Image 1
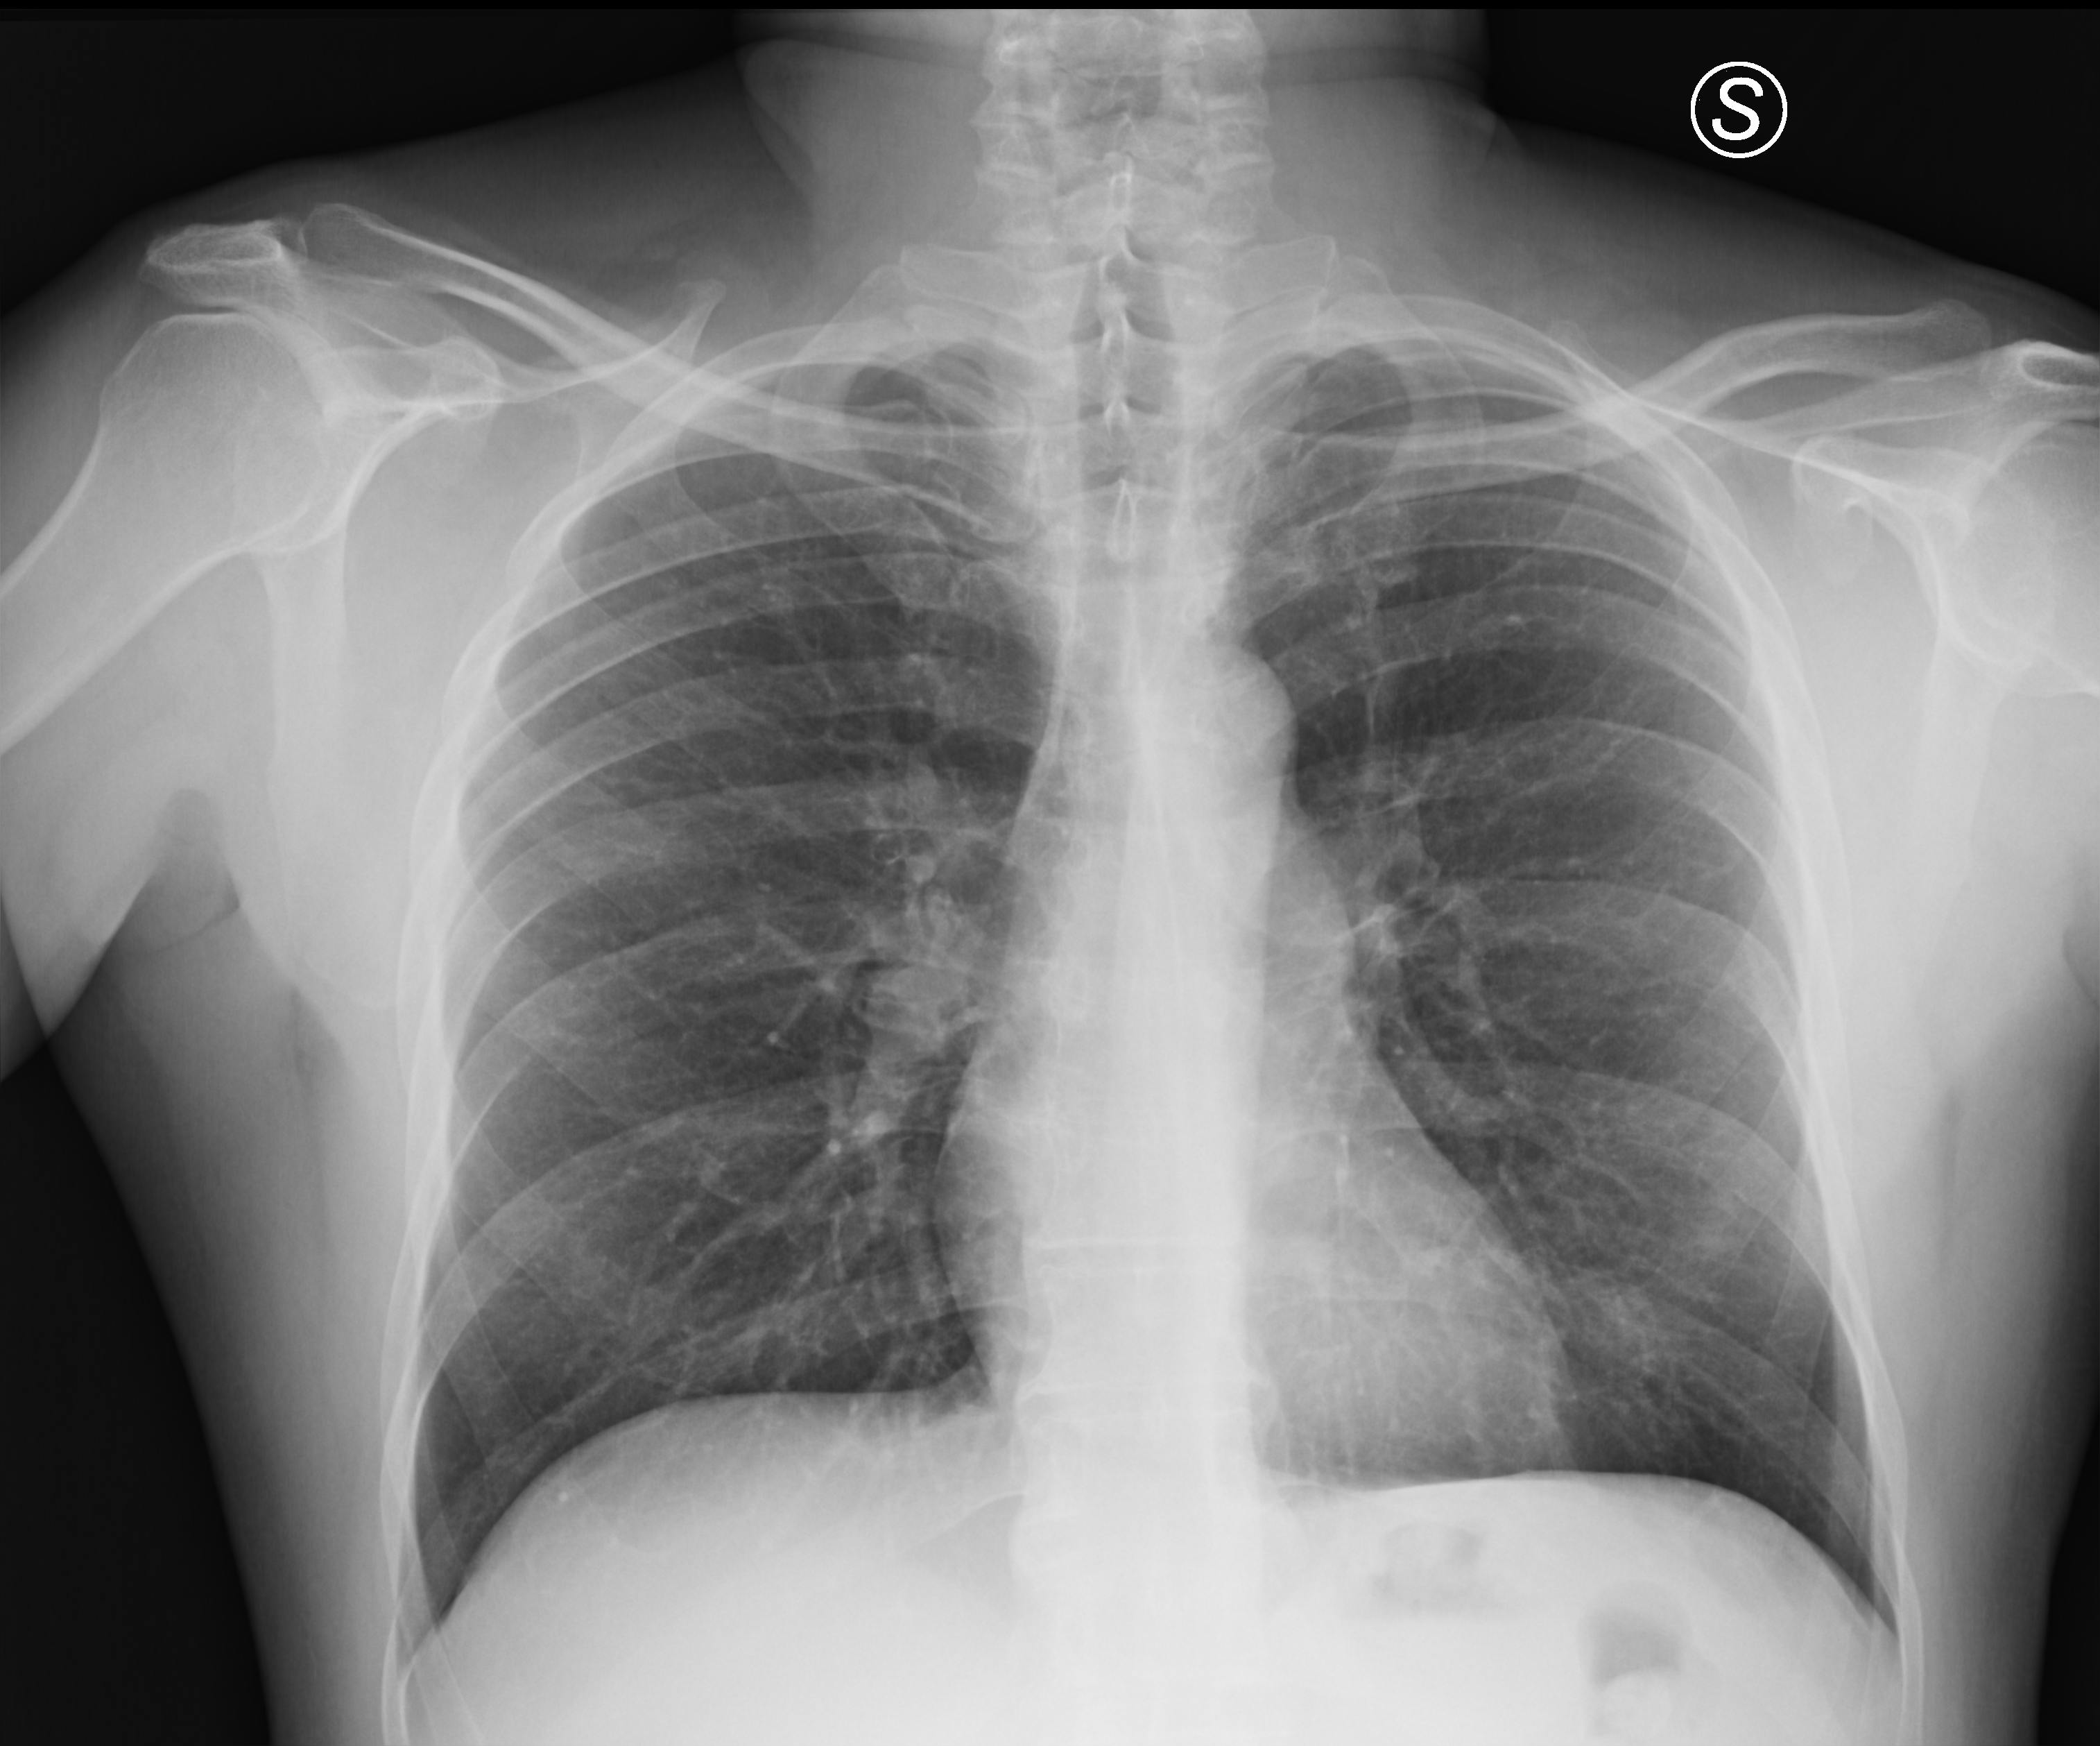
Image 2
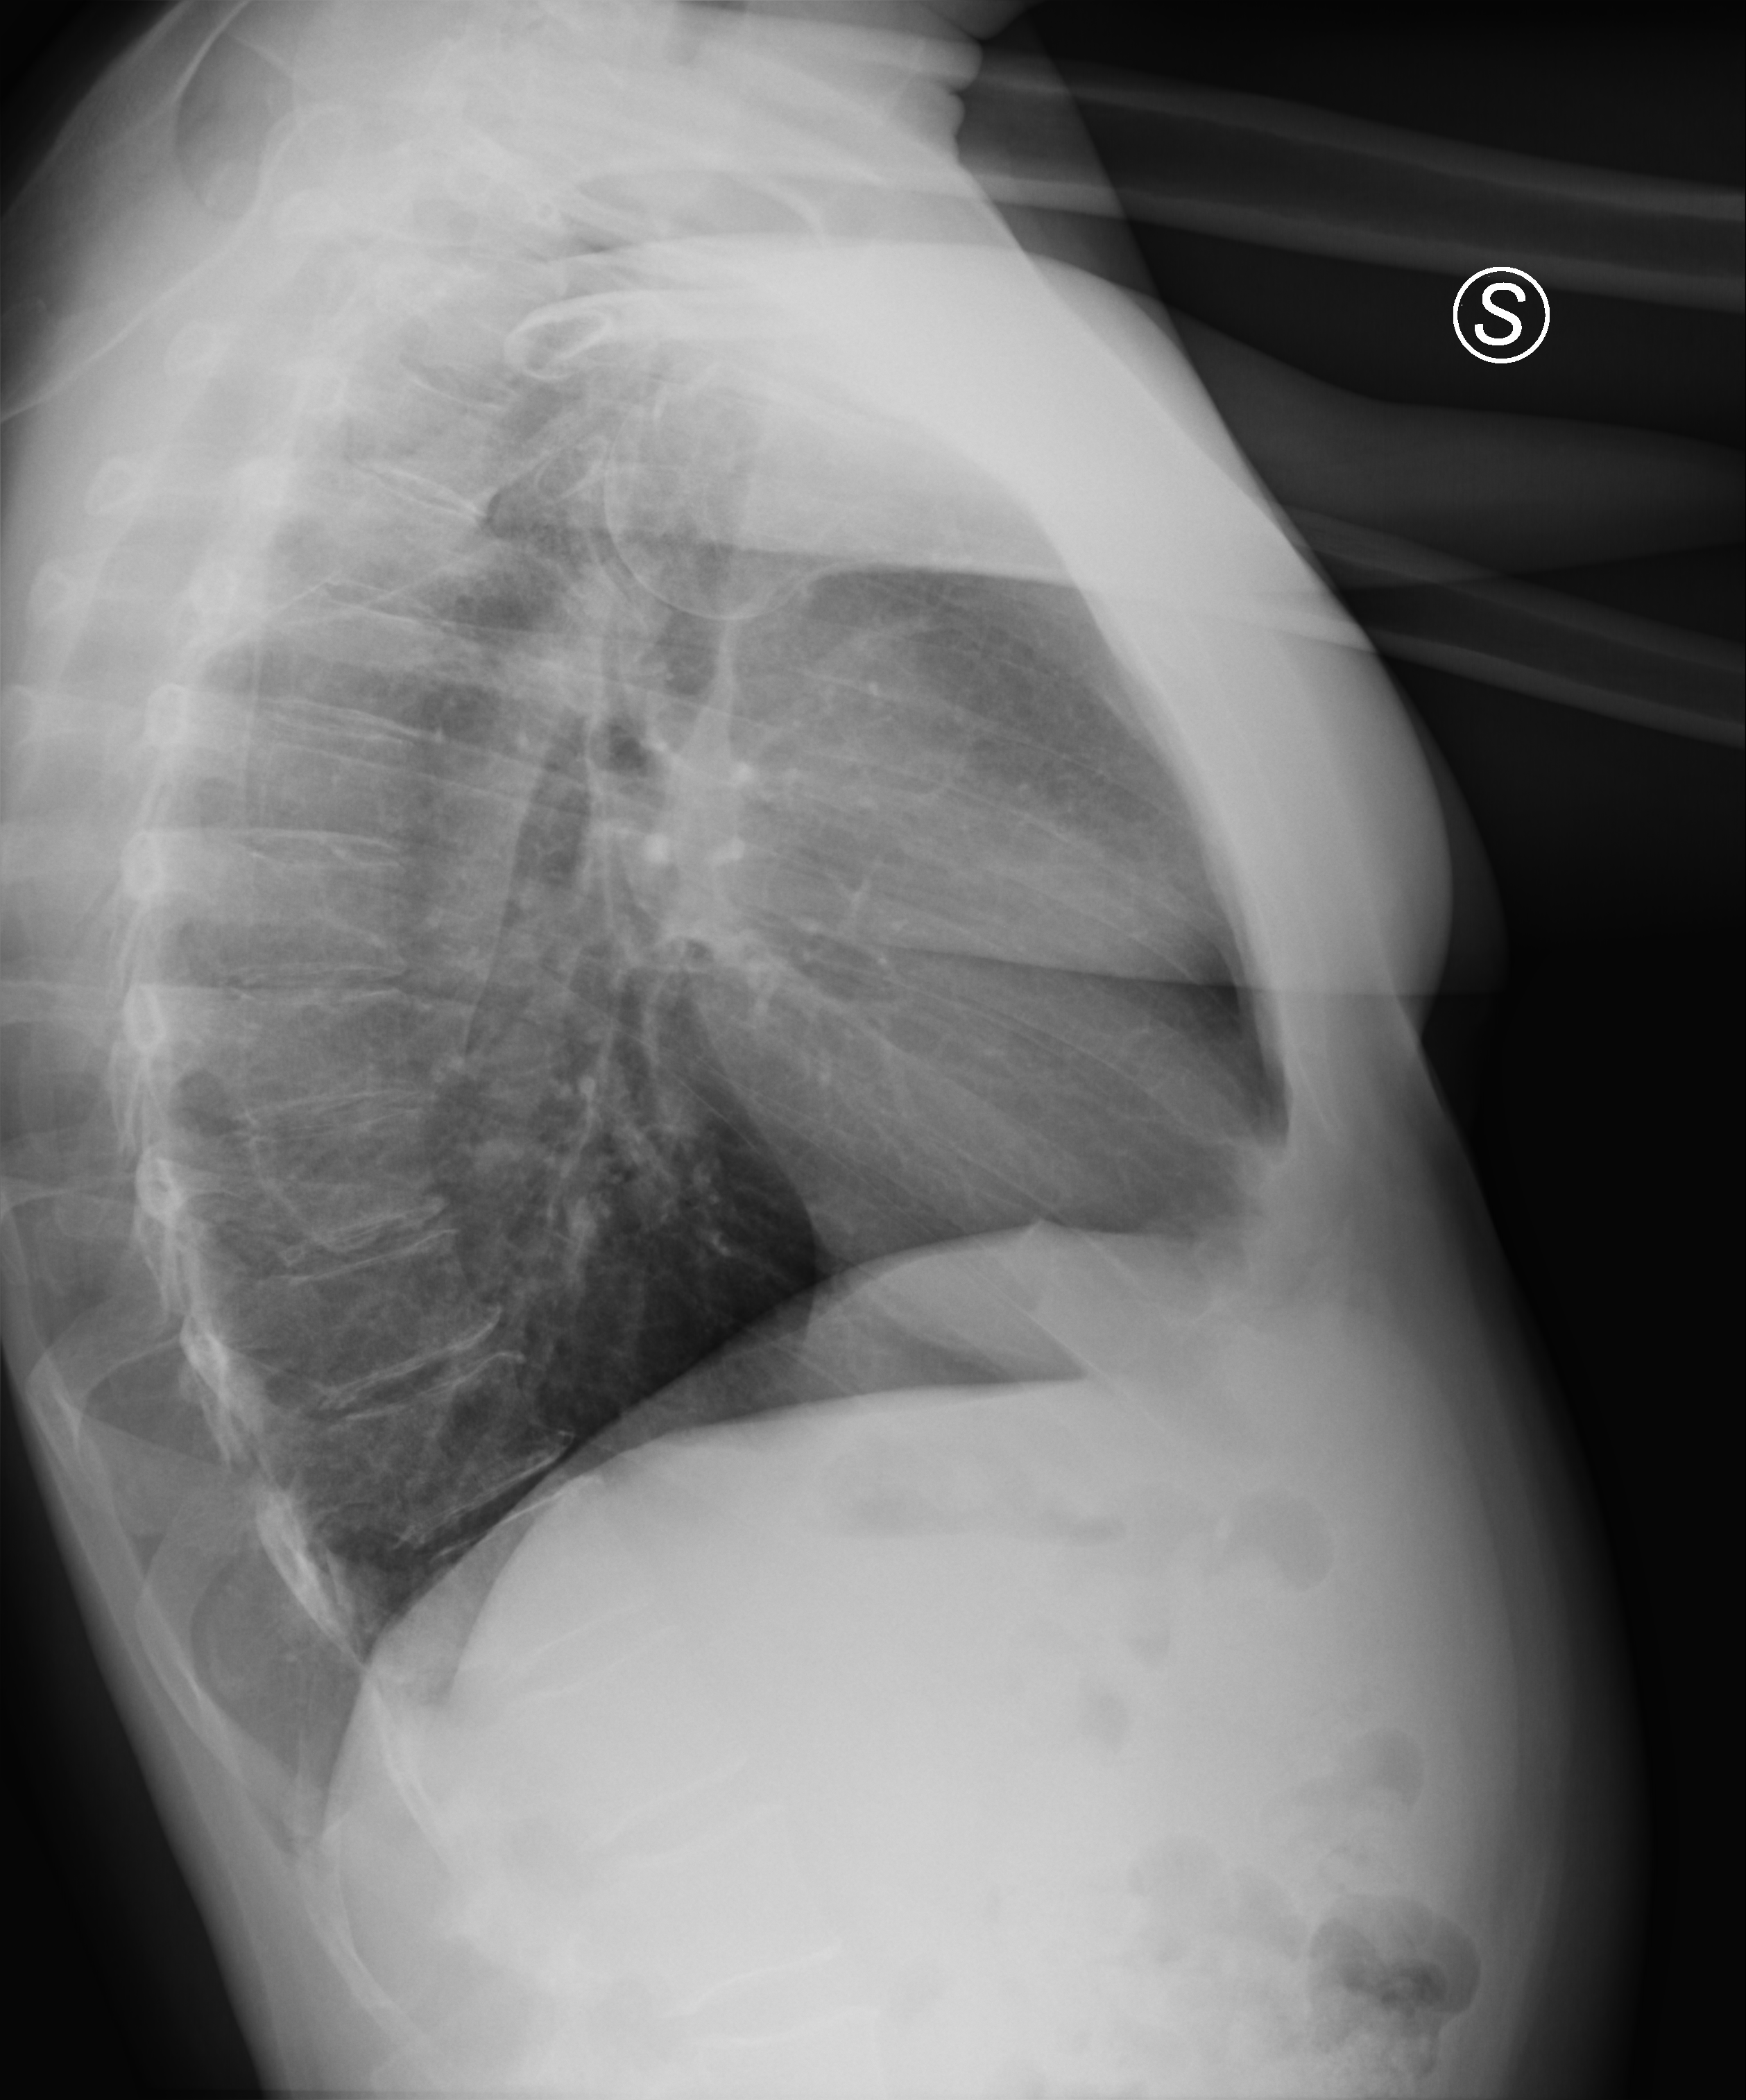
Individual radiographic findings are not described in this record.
Chest X-ray, two images: PA (Image 1), lateral (Image 2).
SARS-CoV-2 swab:
Negative.
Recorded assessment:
No apparent lung abnormality.